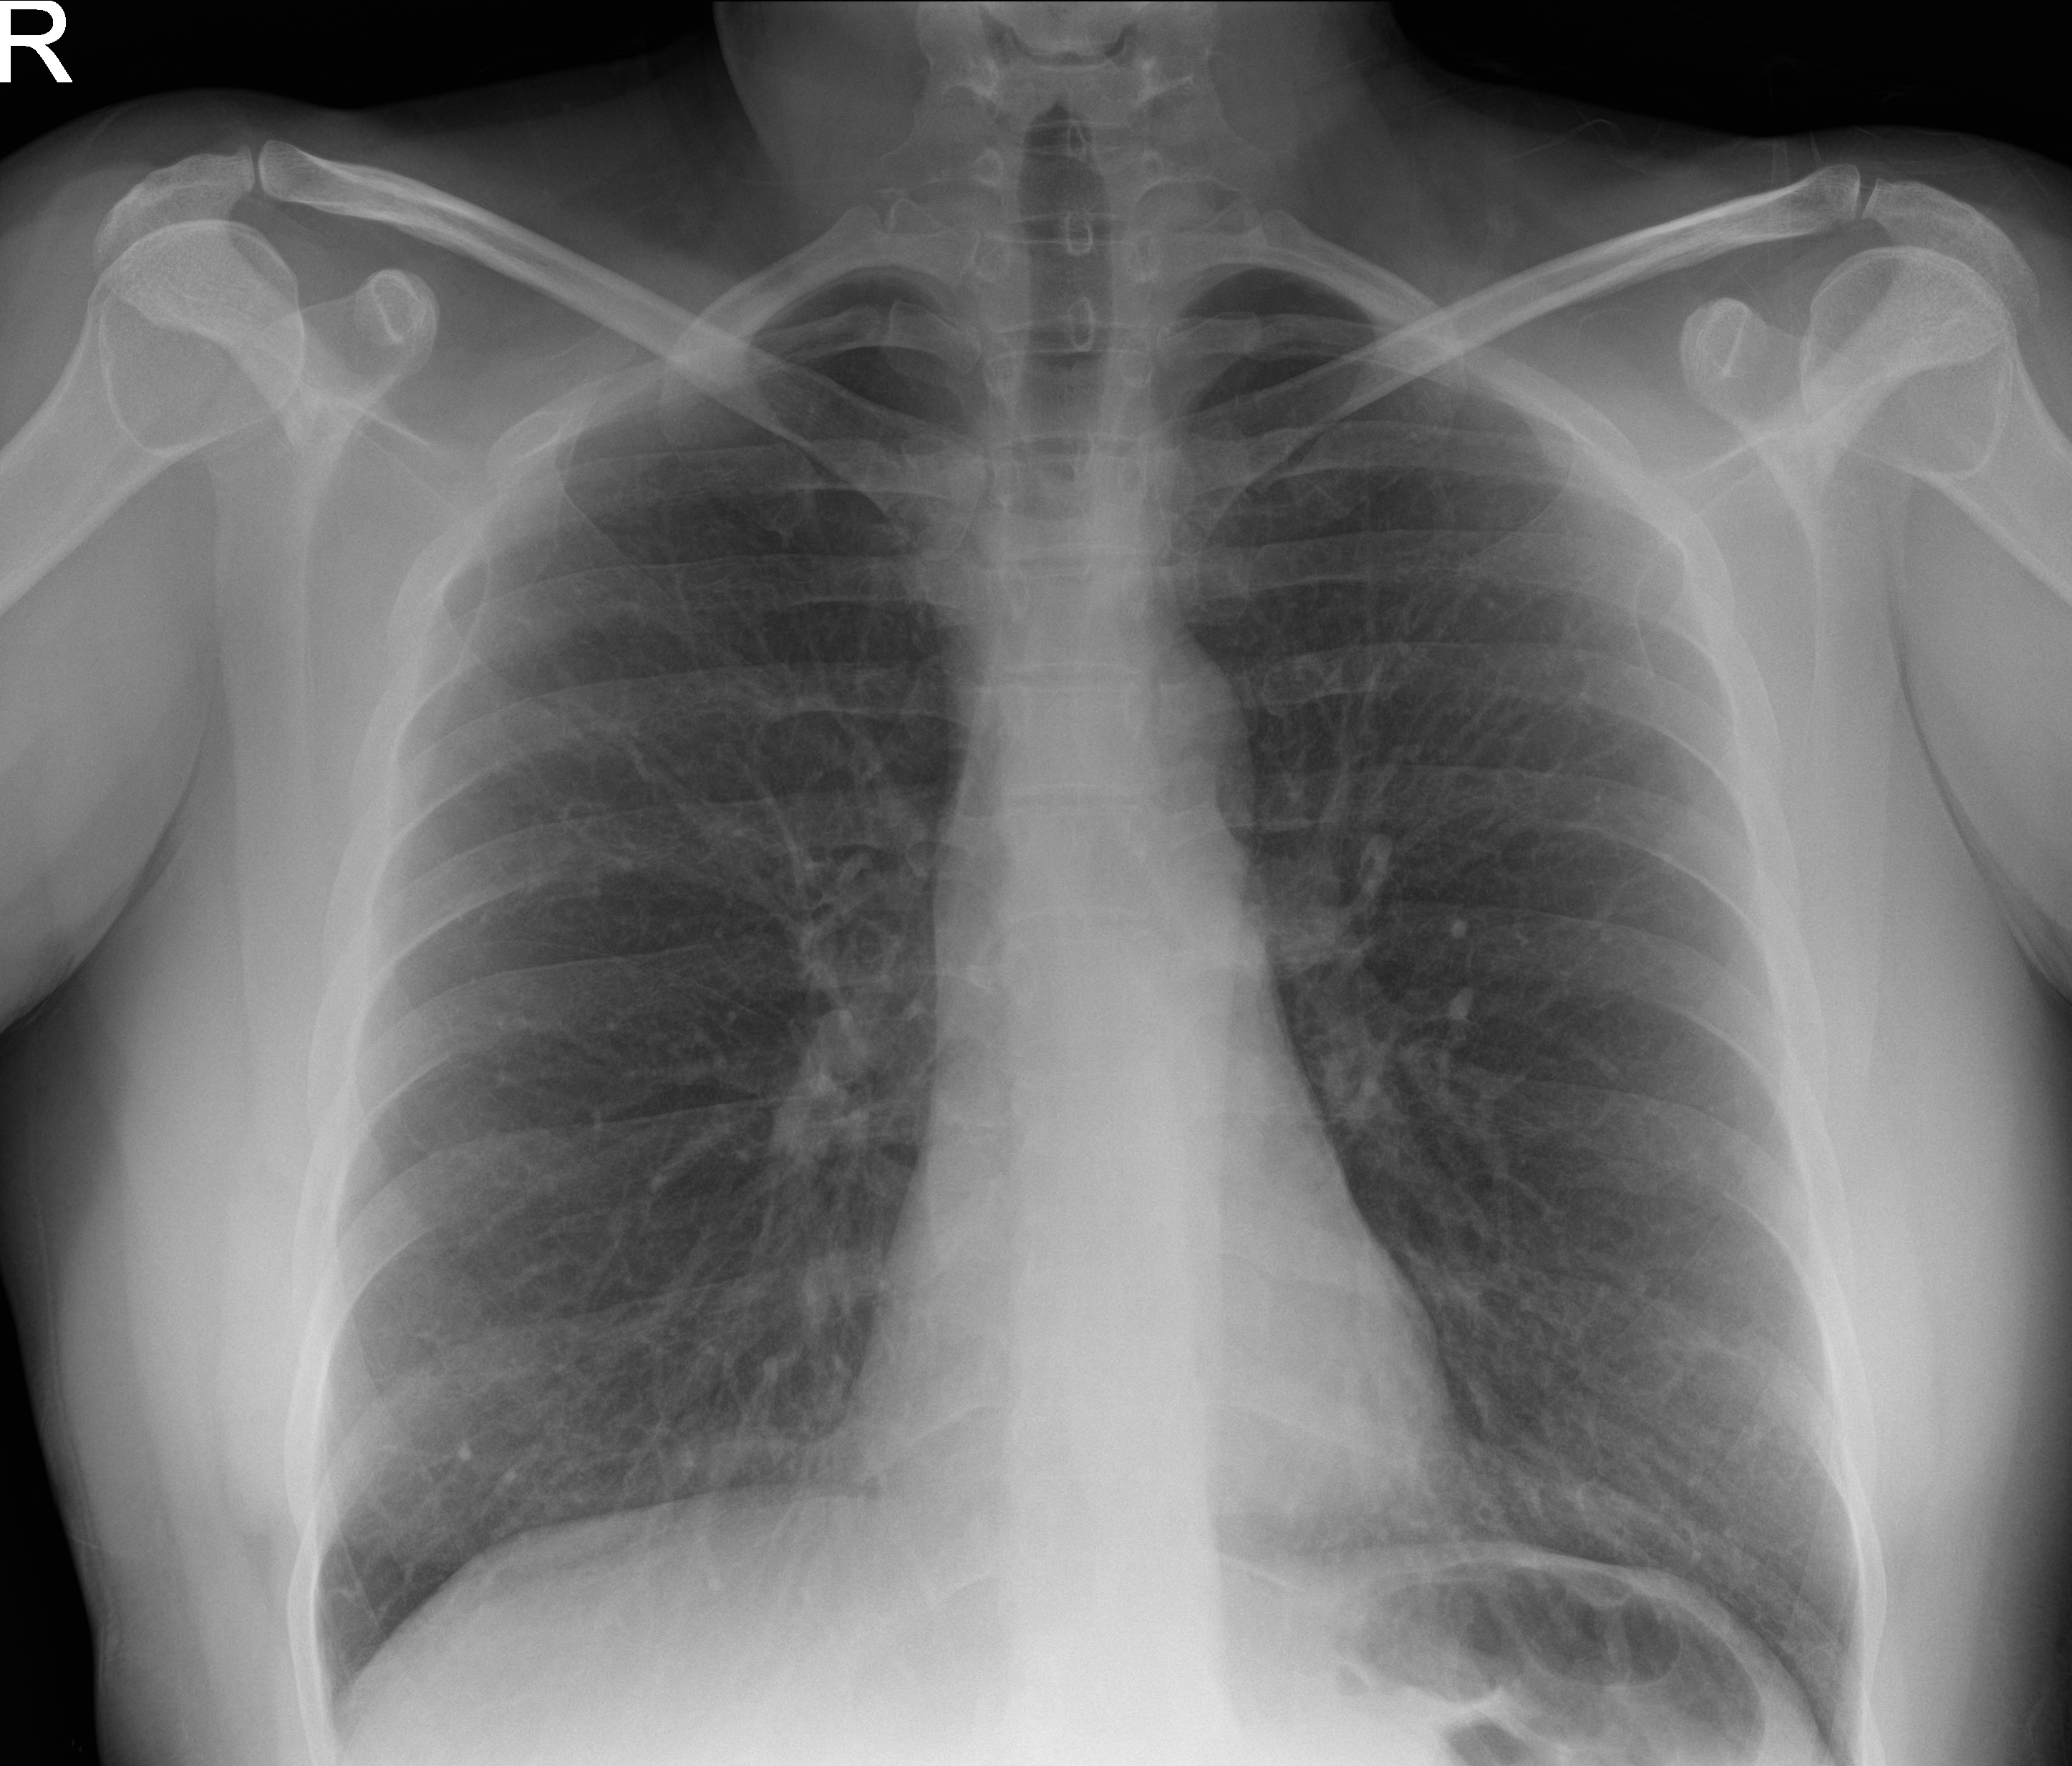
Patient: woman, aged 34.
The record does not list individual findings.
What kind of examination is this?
Examination: chest radiograph, single PA (posteroanterior) view.
The nasopharyngeal swab was negative for SARS-CoV-2.